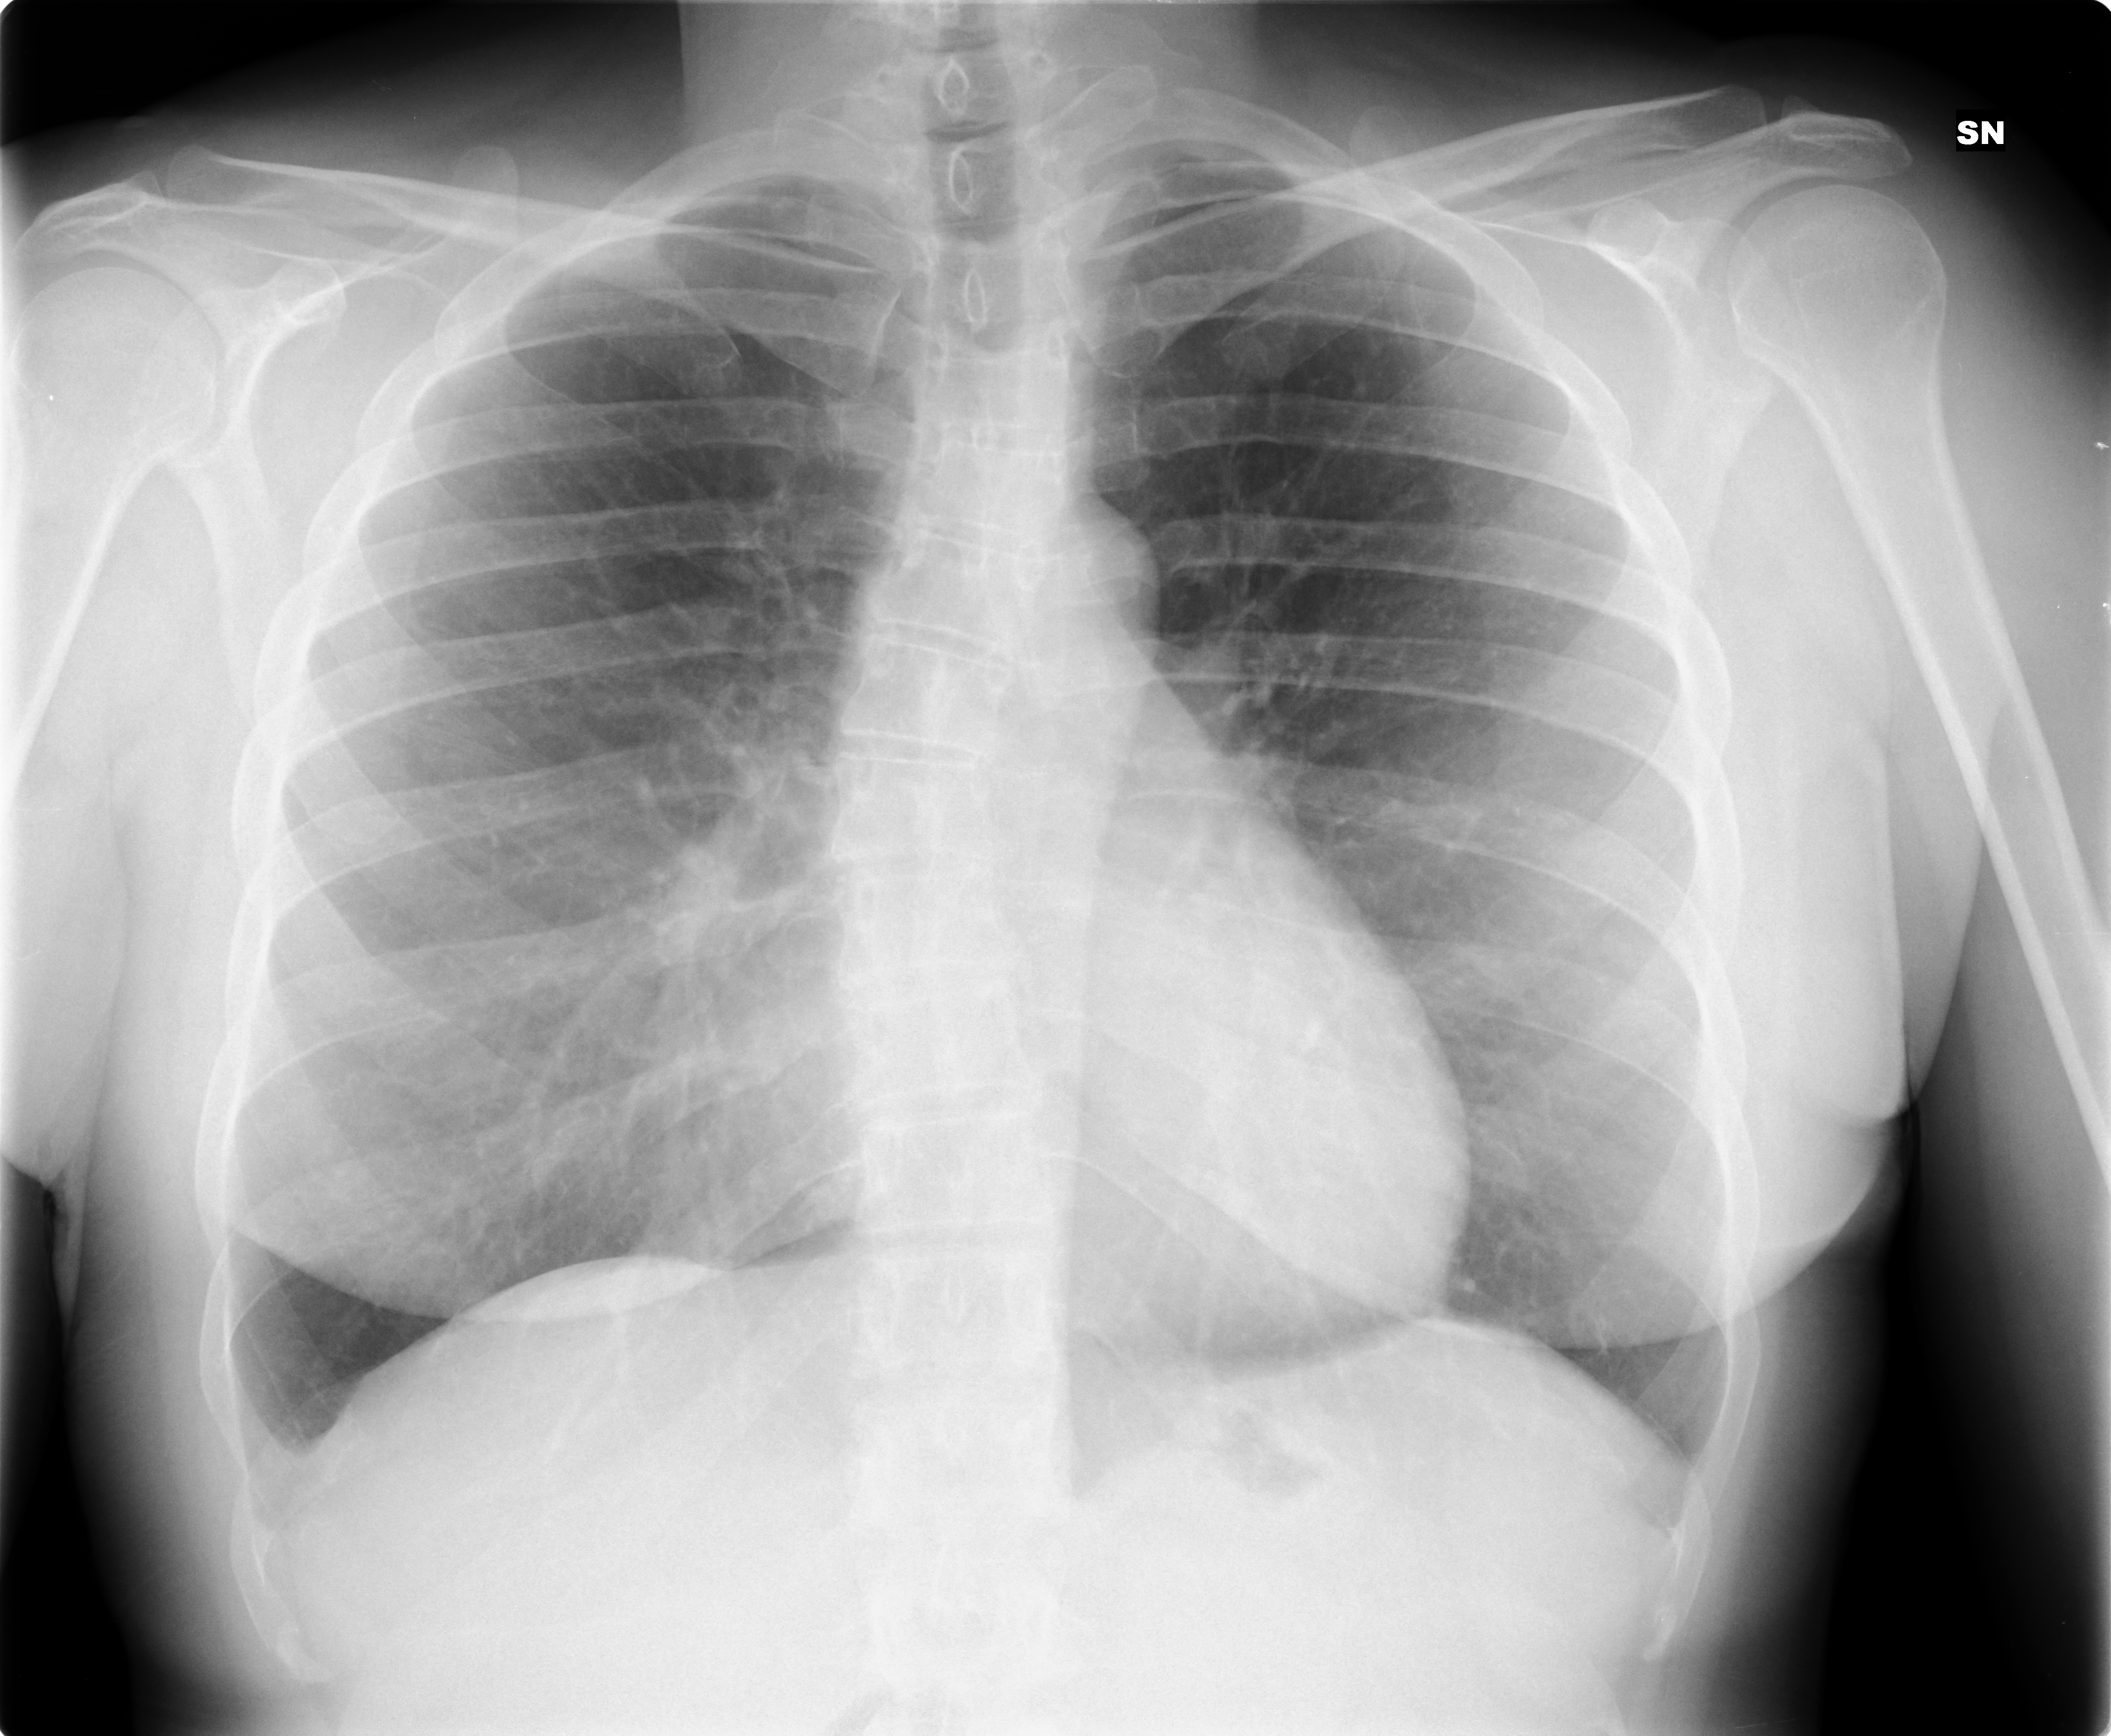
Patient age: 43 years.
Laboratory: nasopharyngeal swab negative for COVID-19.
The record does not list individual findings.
Examination: chest radiograph
Sex: female
Radiologist review: no apparent lung pathology